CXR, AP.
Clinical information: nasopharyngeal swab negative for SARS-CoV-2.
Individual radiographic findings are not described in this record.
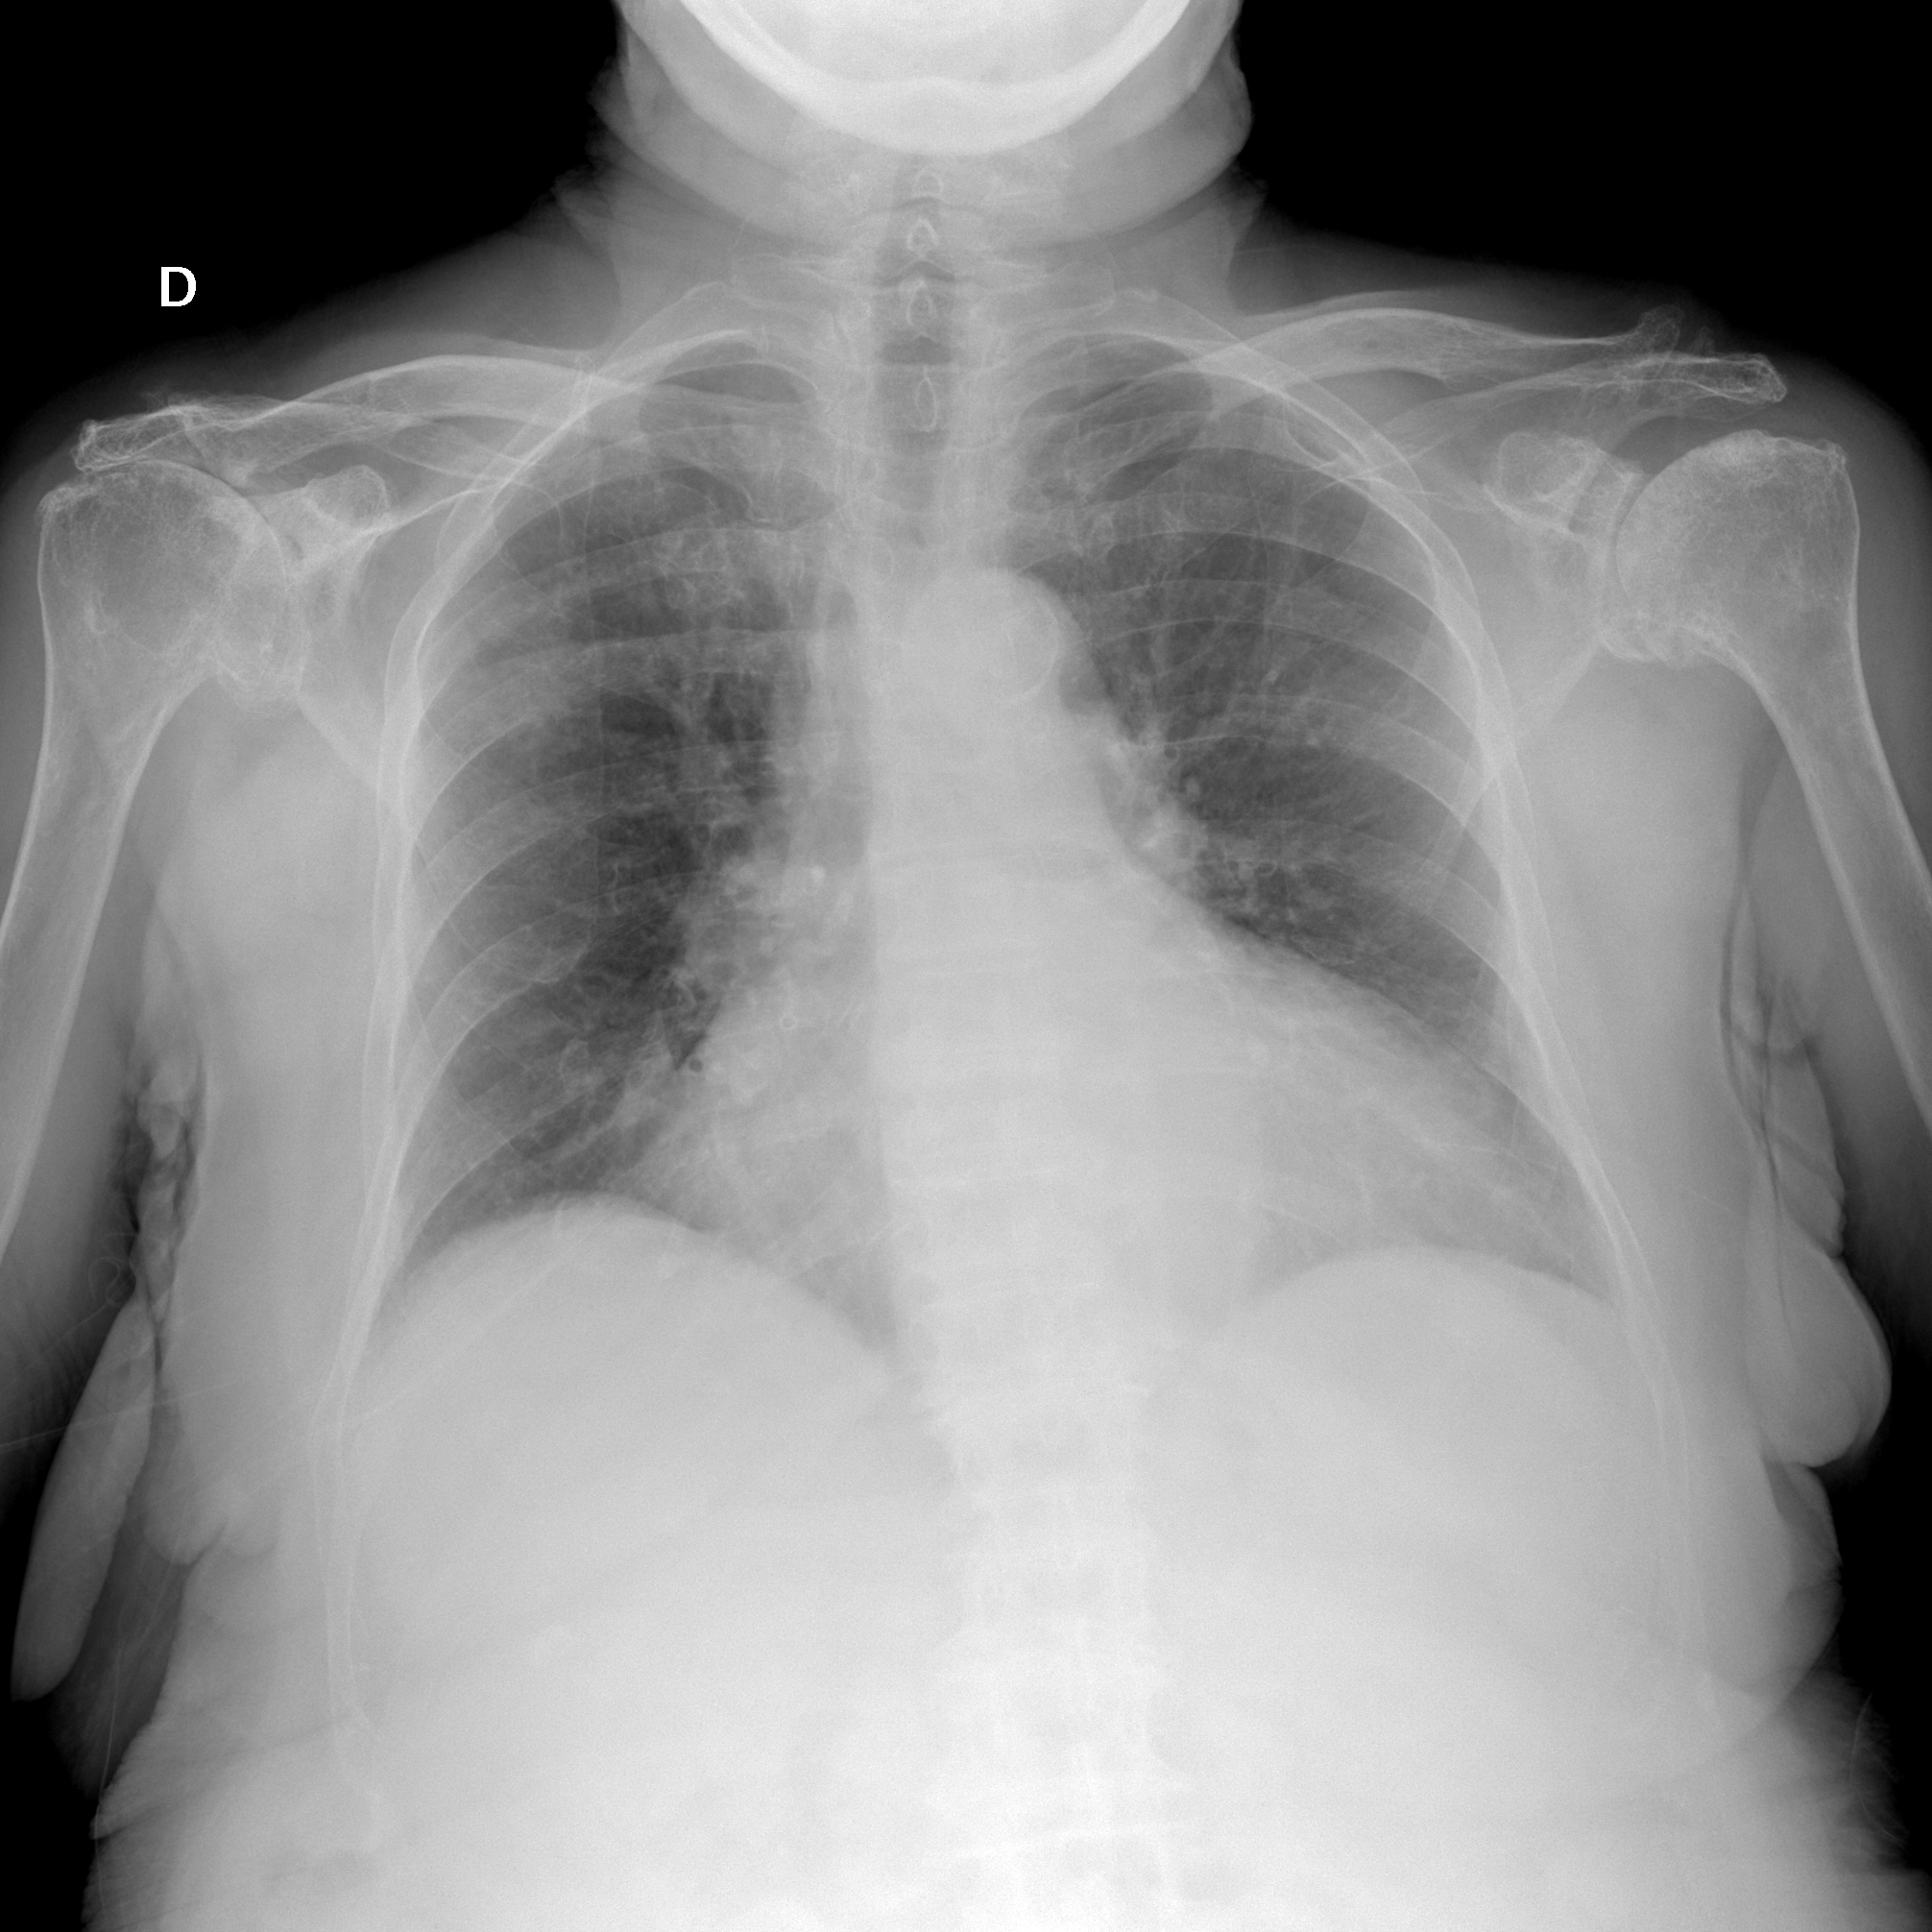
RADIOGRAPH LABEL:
No apparent lung abnormality.